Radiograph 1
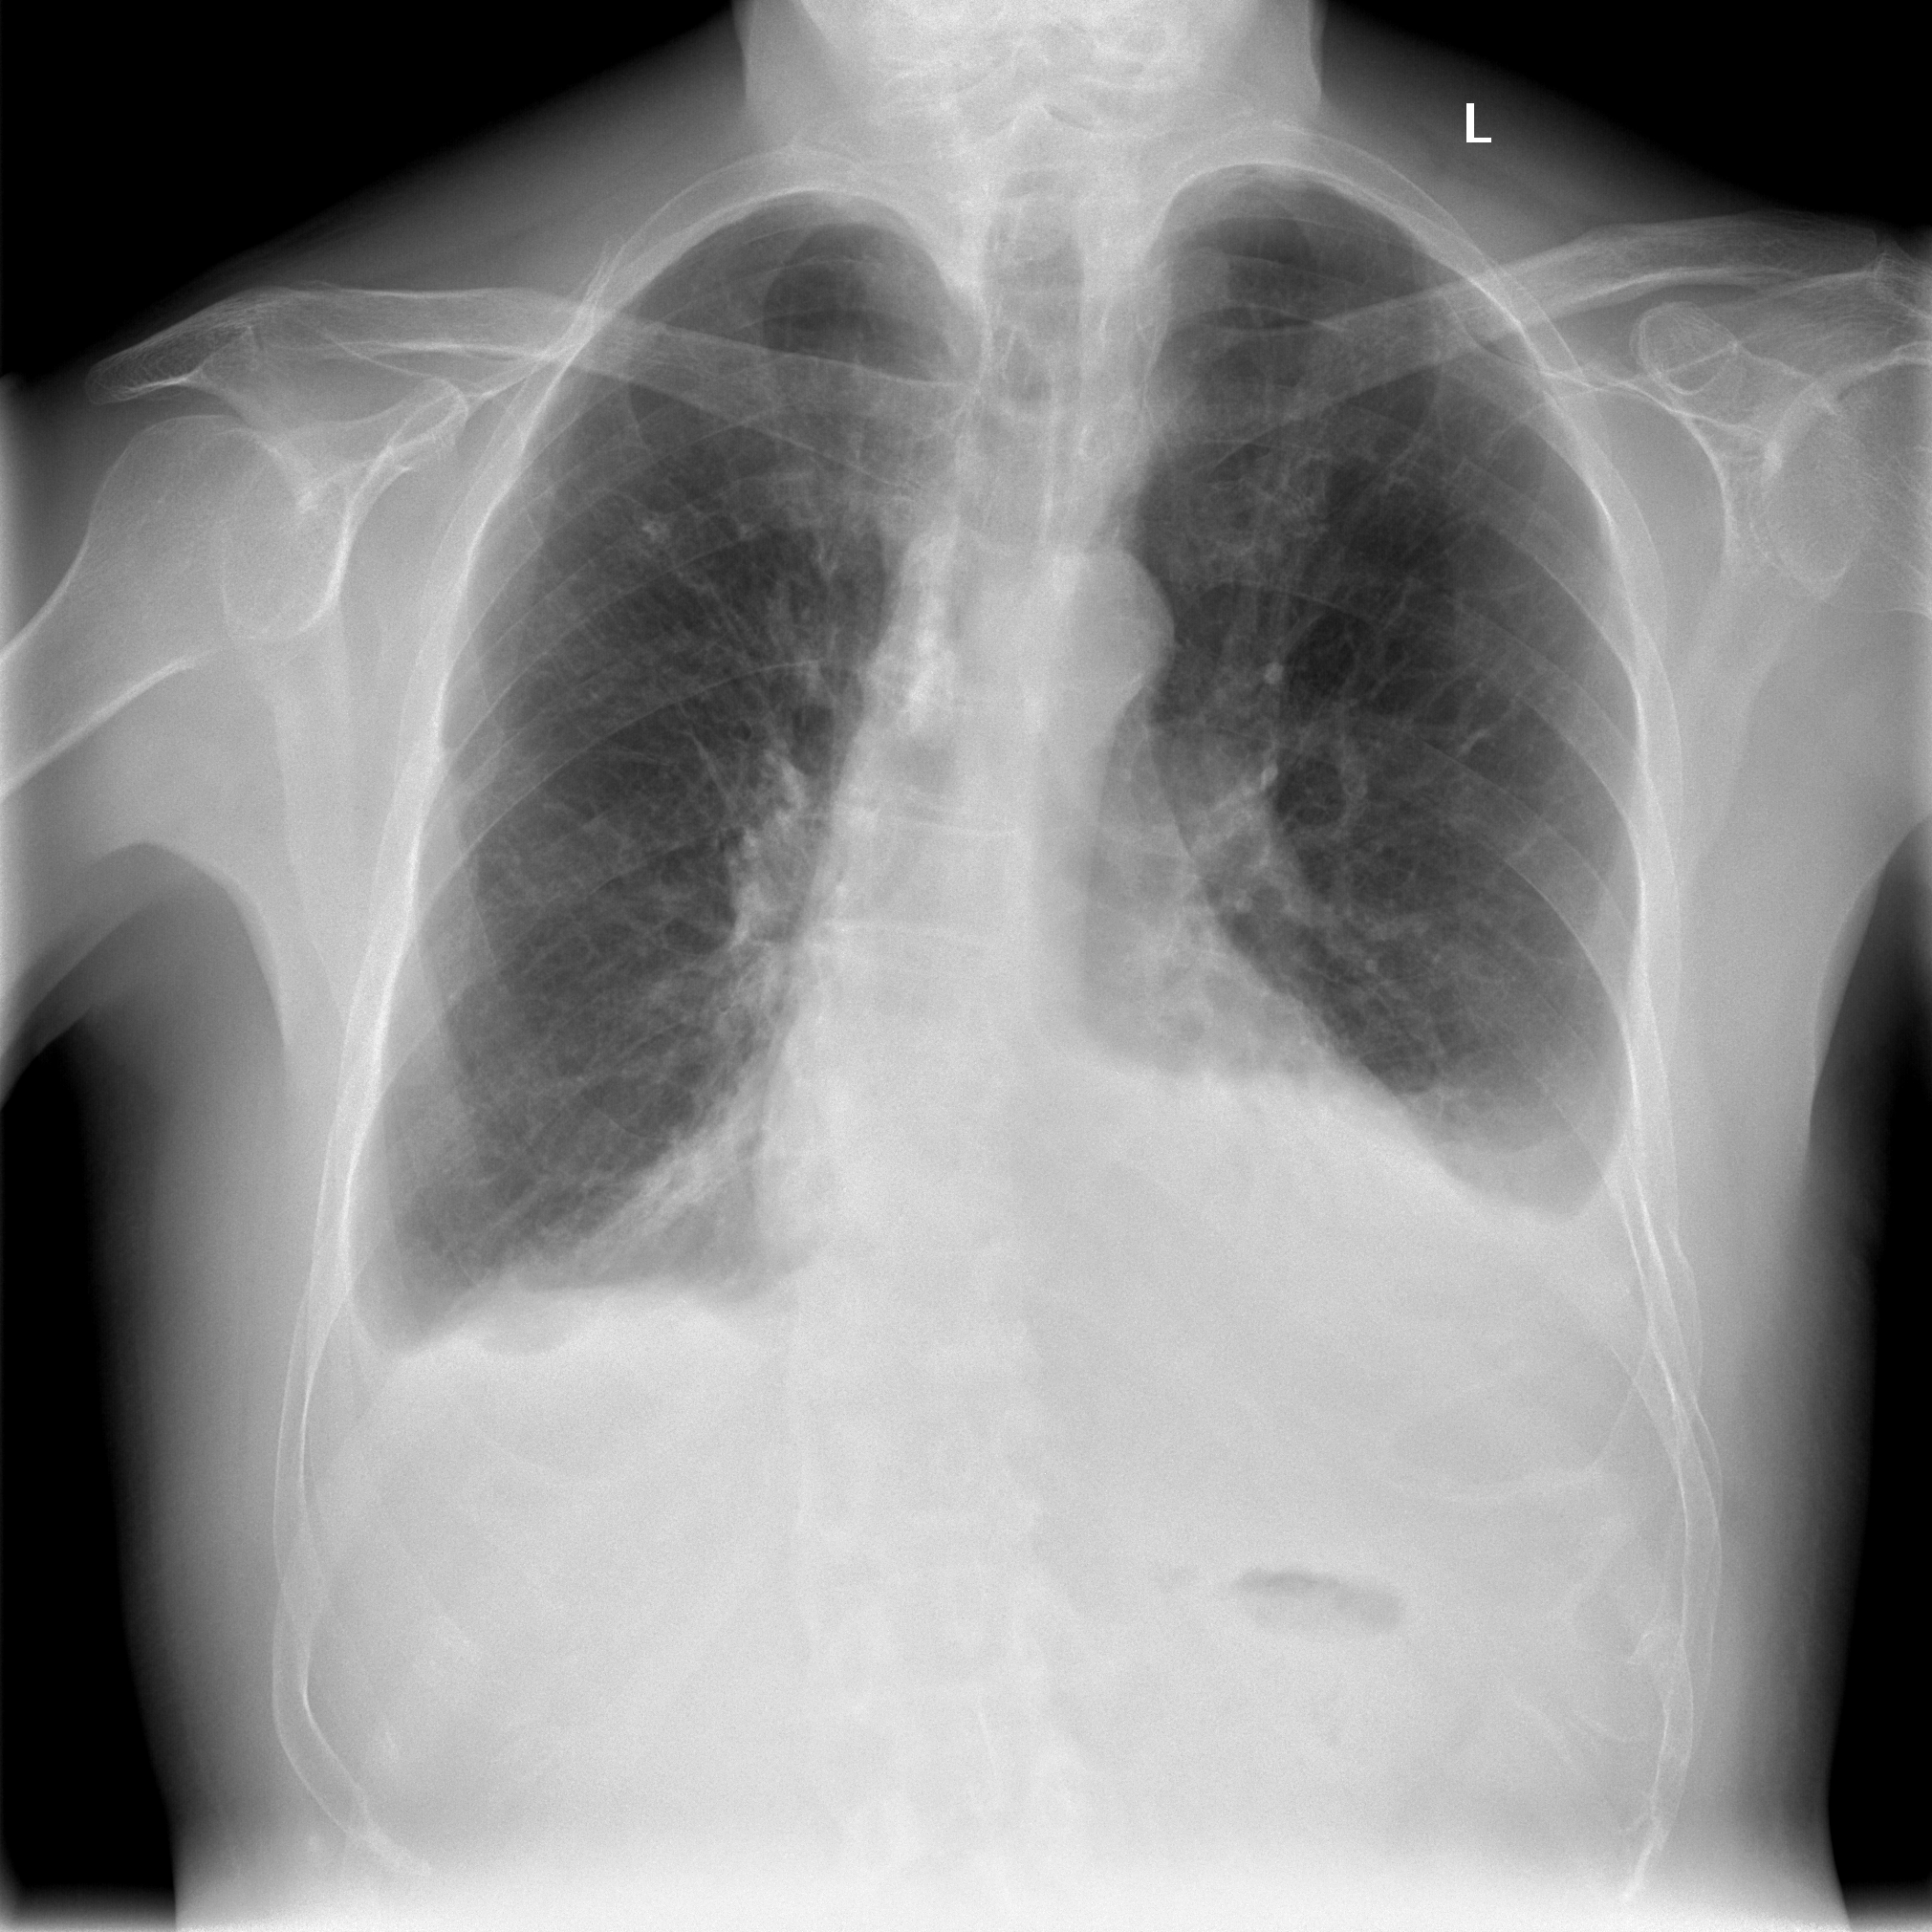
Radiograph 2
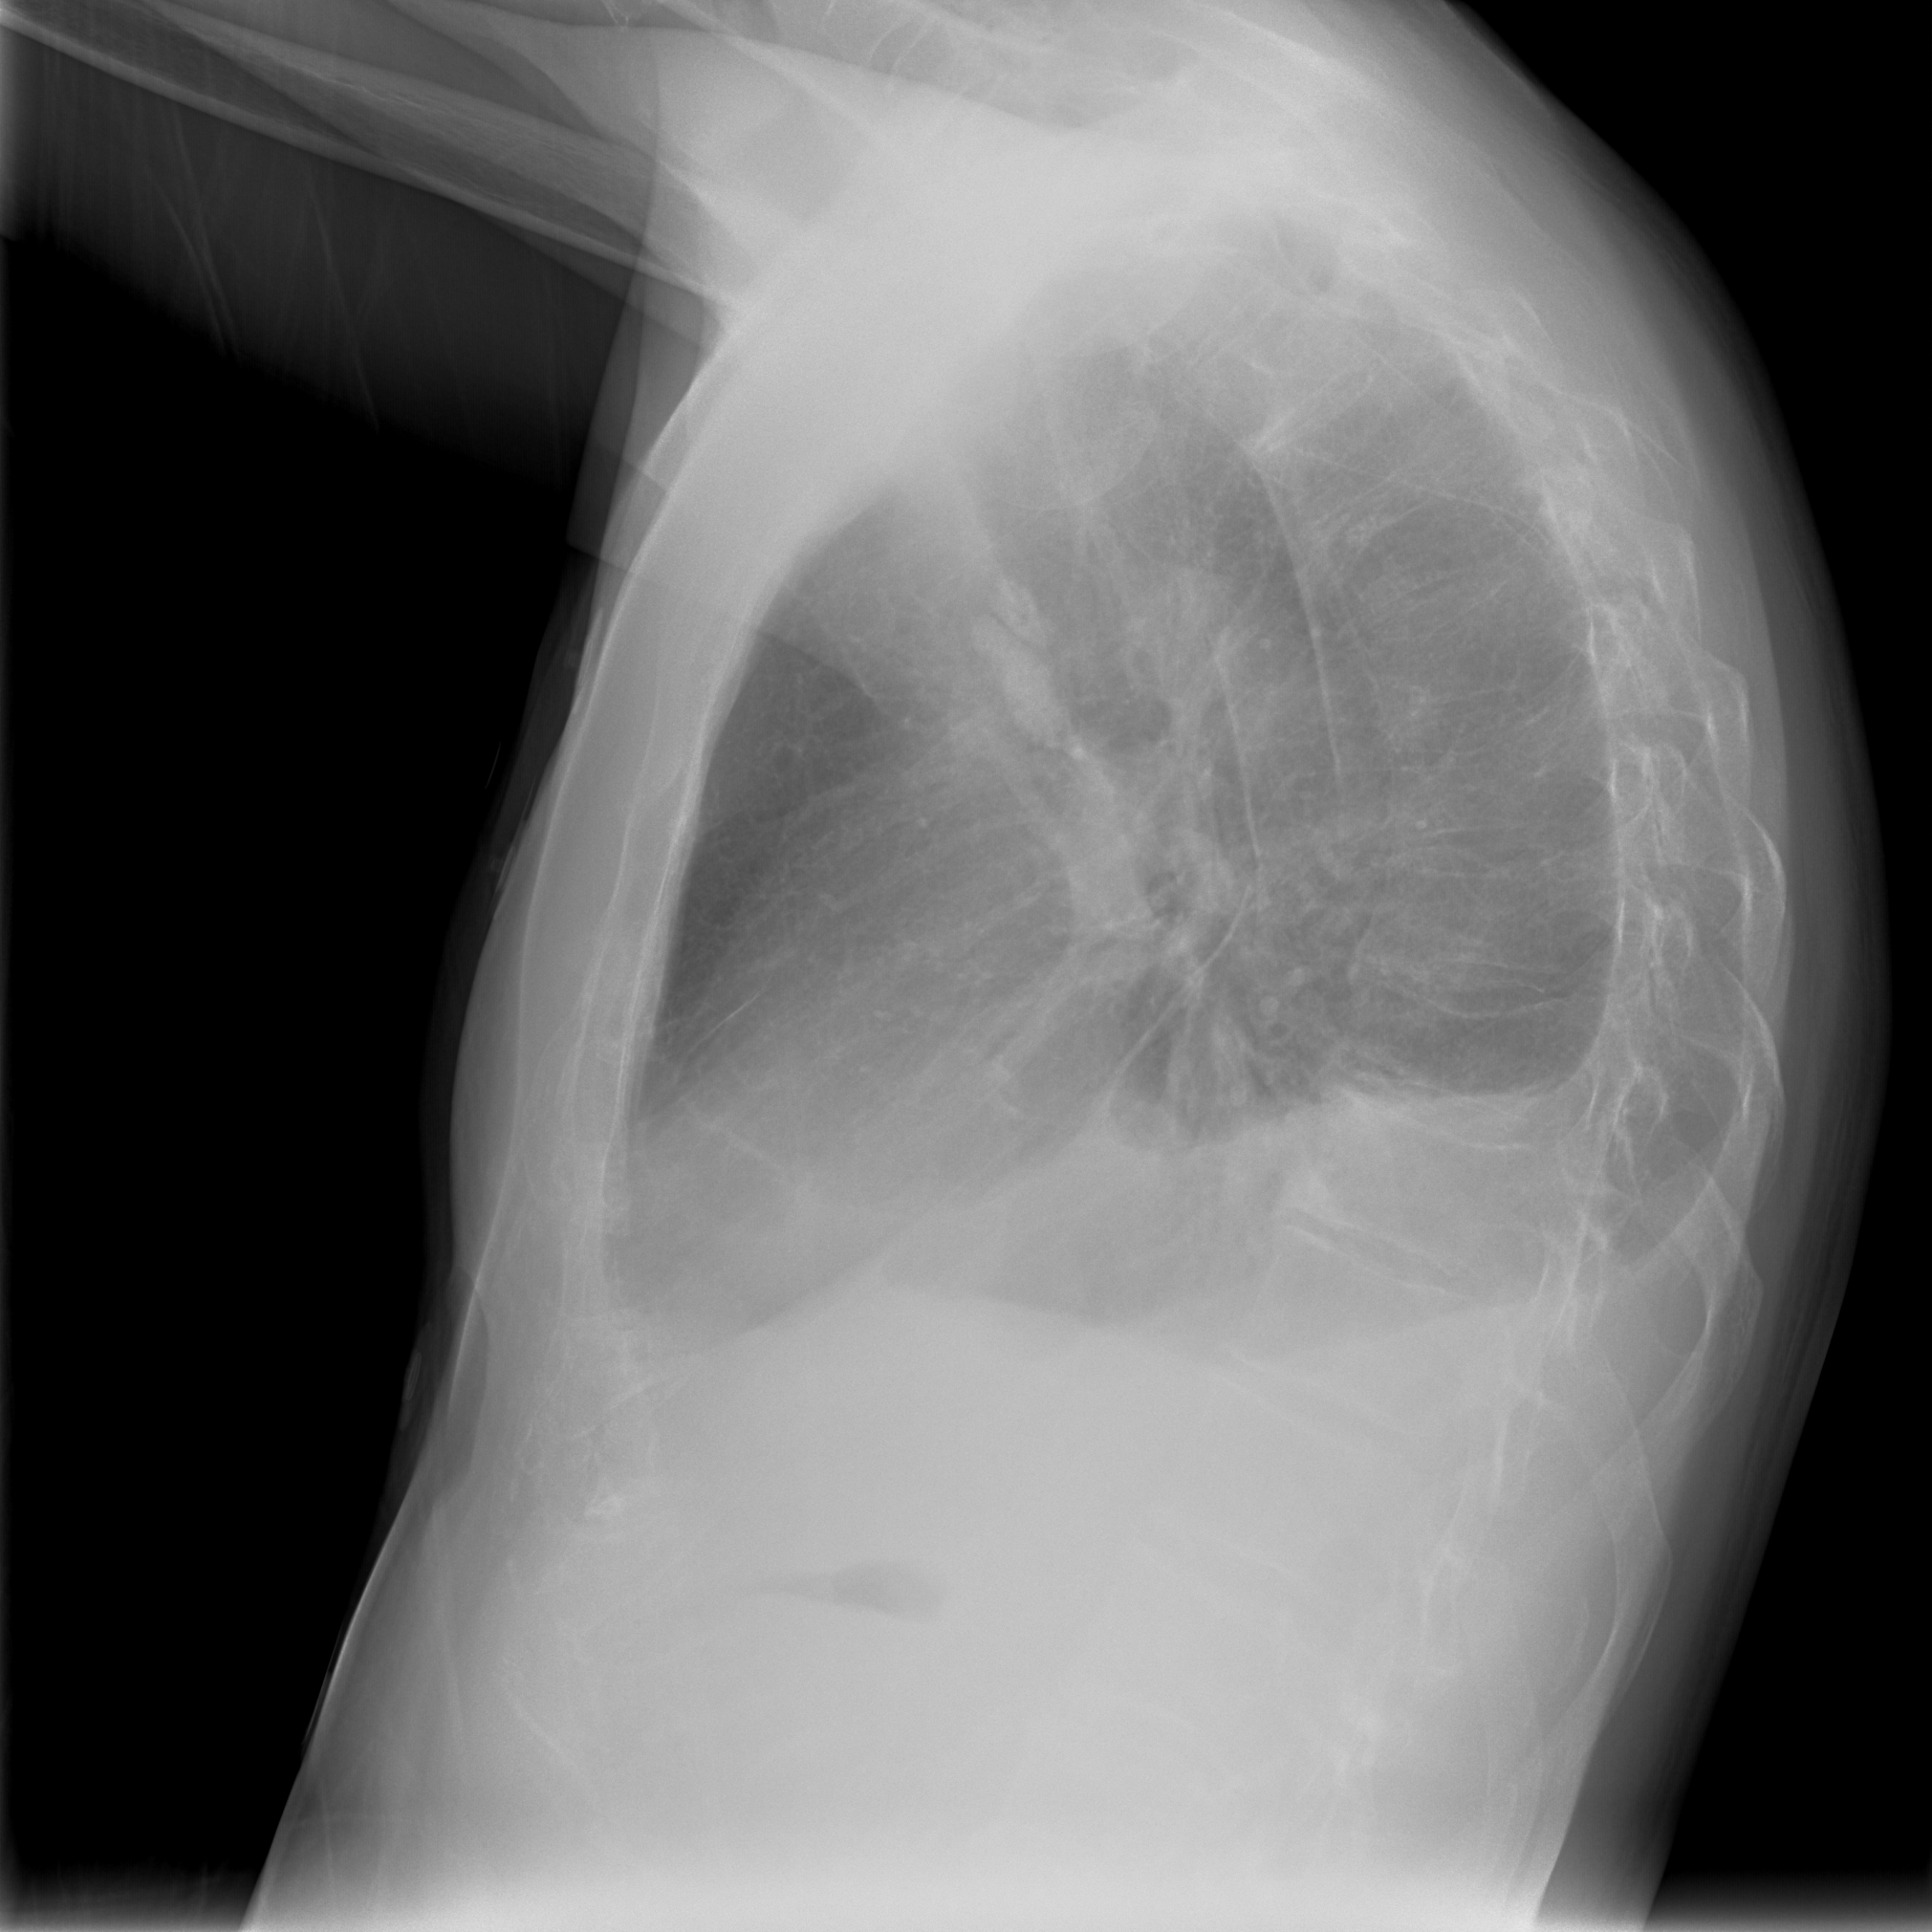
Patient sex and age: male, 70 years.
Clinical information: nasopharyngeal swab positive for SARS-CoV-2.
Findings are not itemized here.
Chest radiographs from one examination: PA (Radiograph 1), lateral (Radiograph 2).
At least one radiological finding was recorded.